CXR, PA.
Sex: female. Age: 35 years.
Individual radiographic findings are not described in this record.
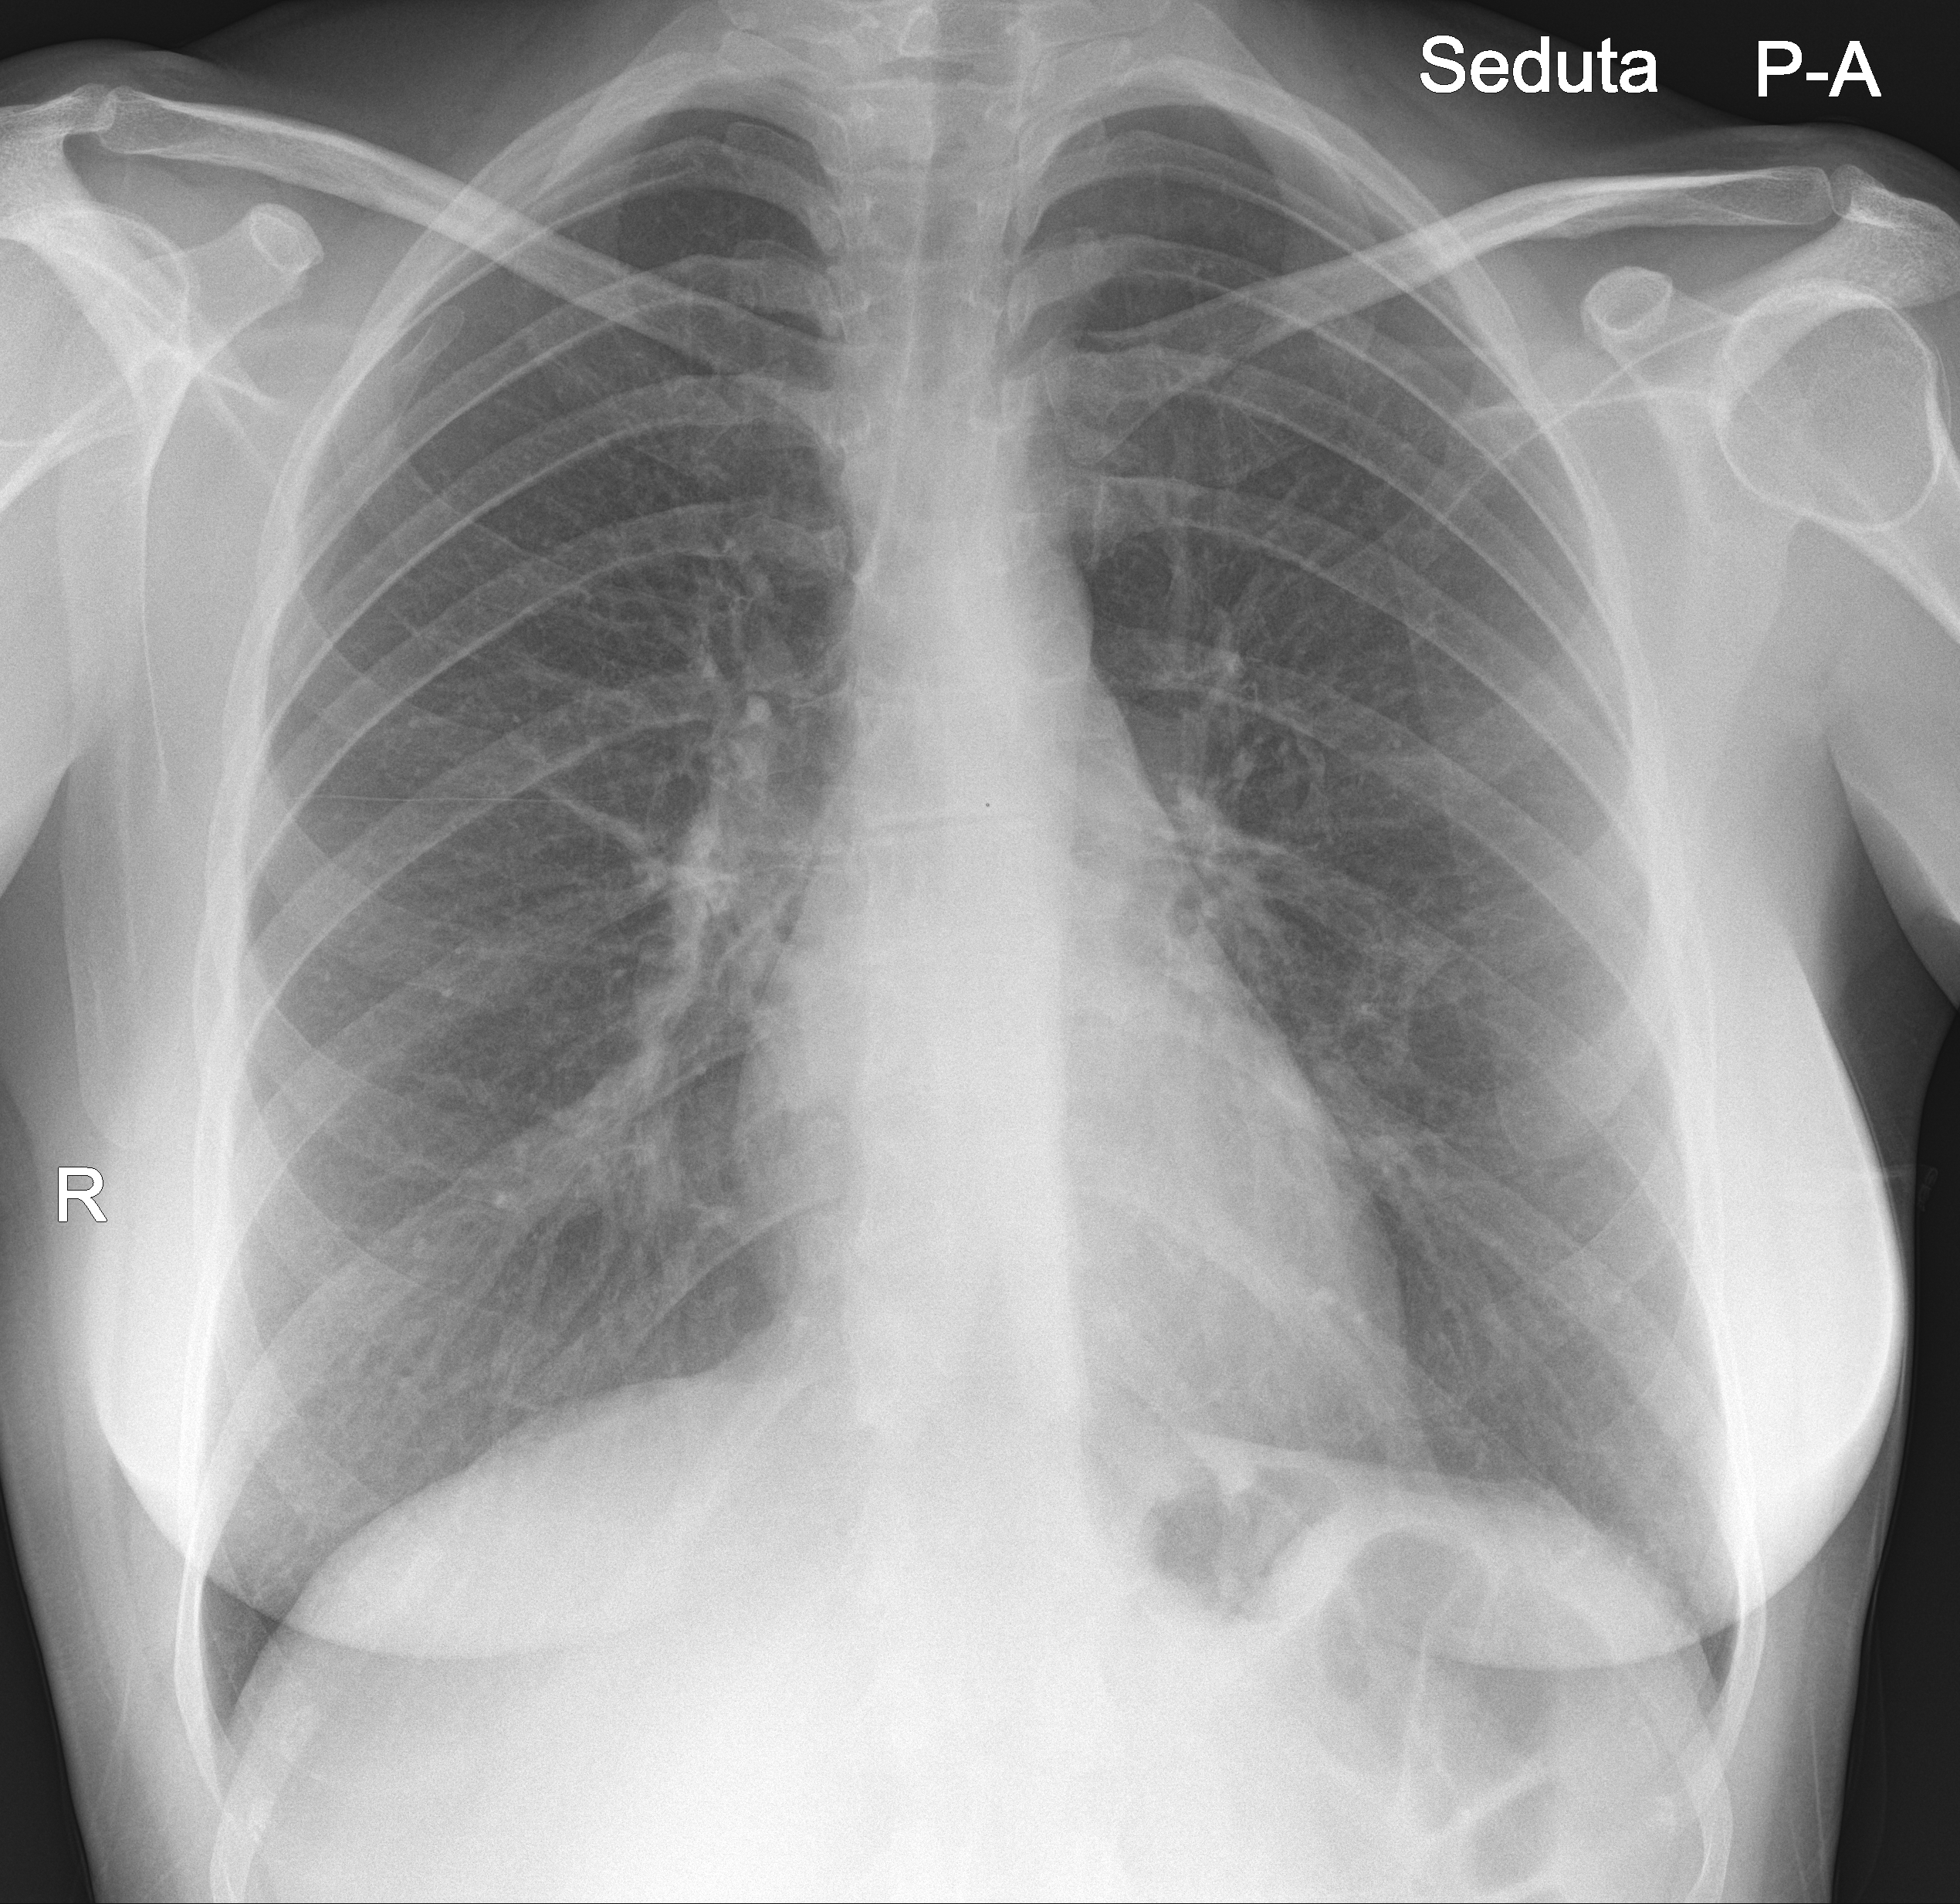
The patient tested negative for COVID-19 on a nasopharyngeal swab.